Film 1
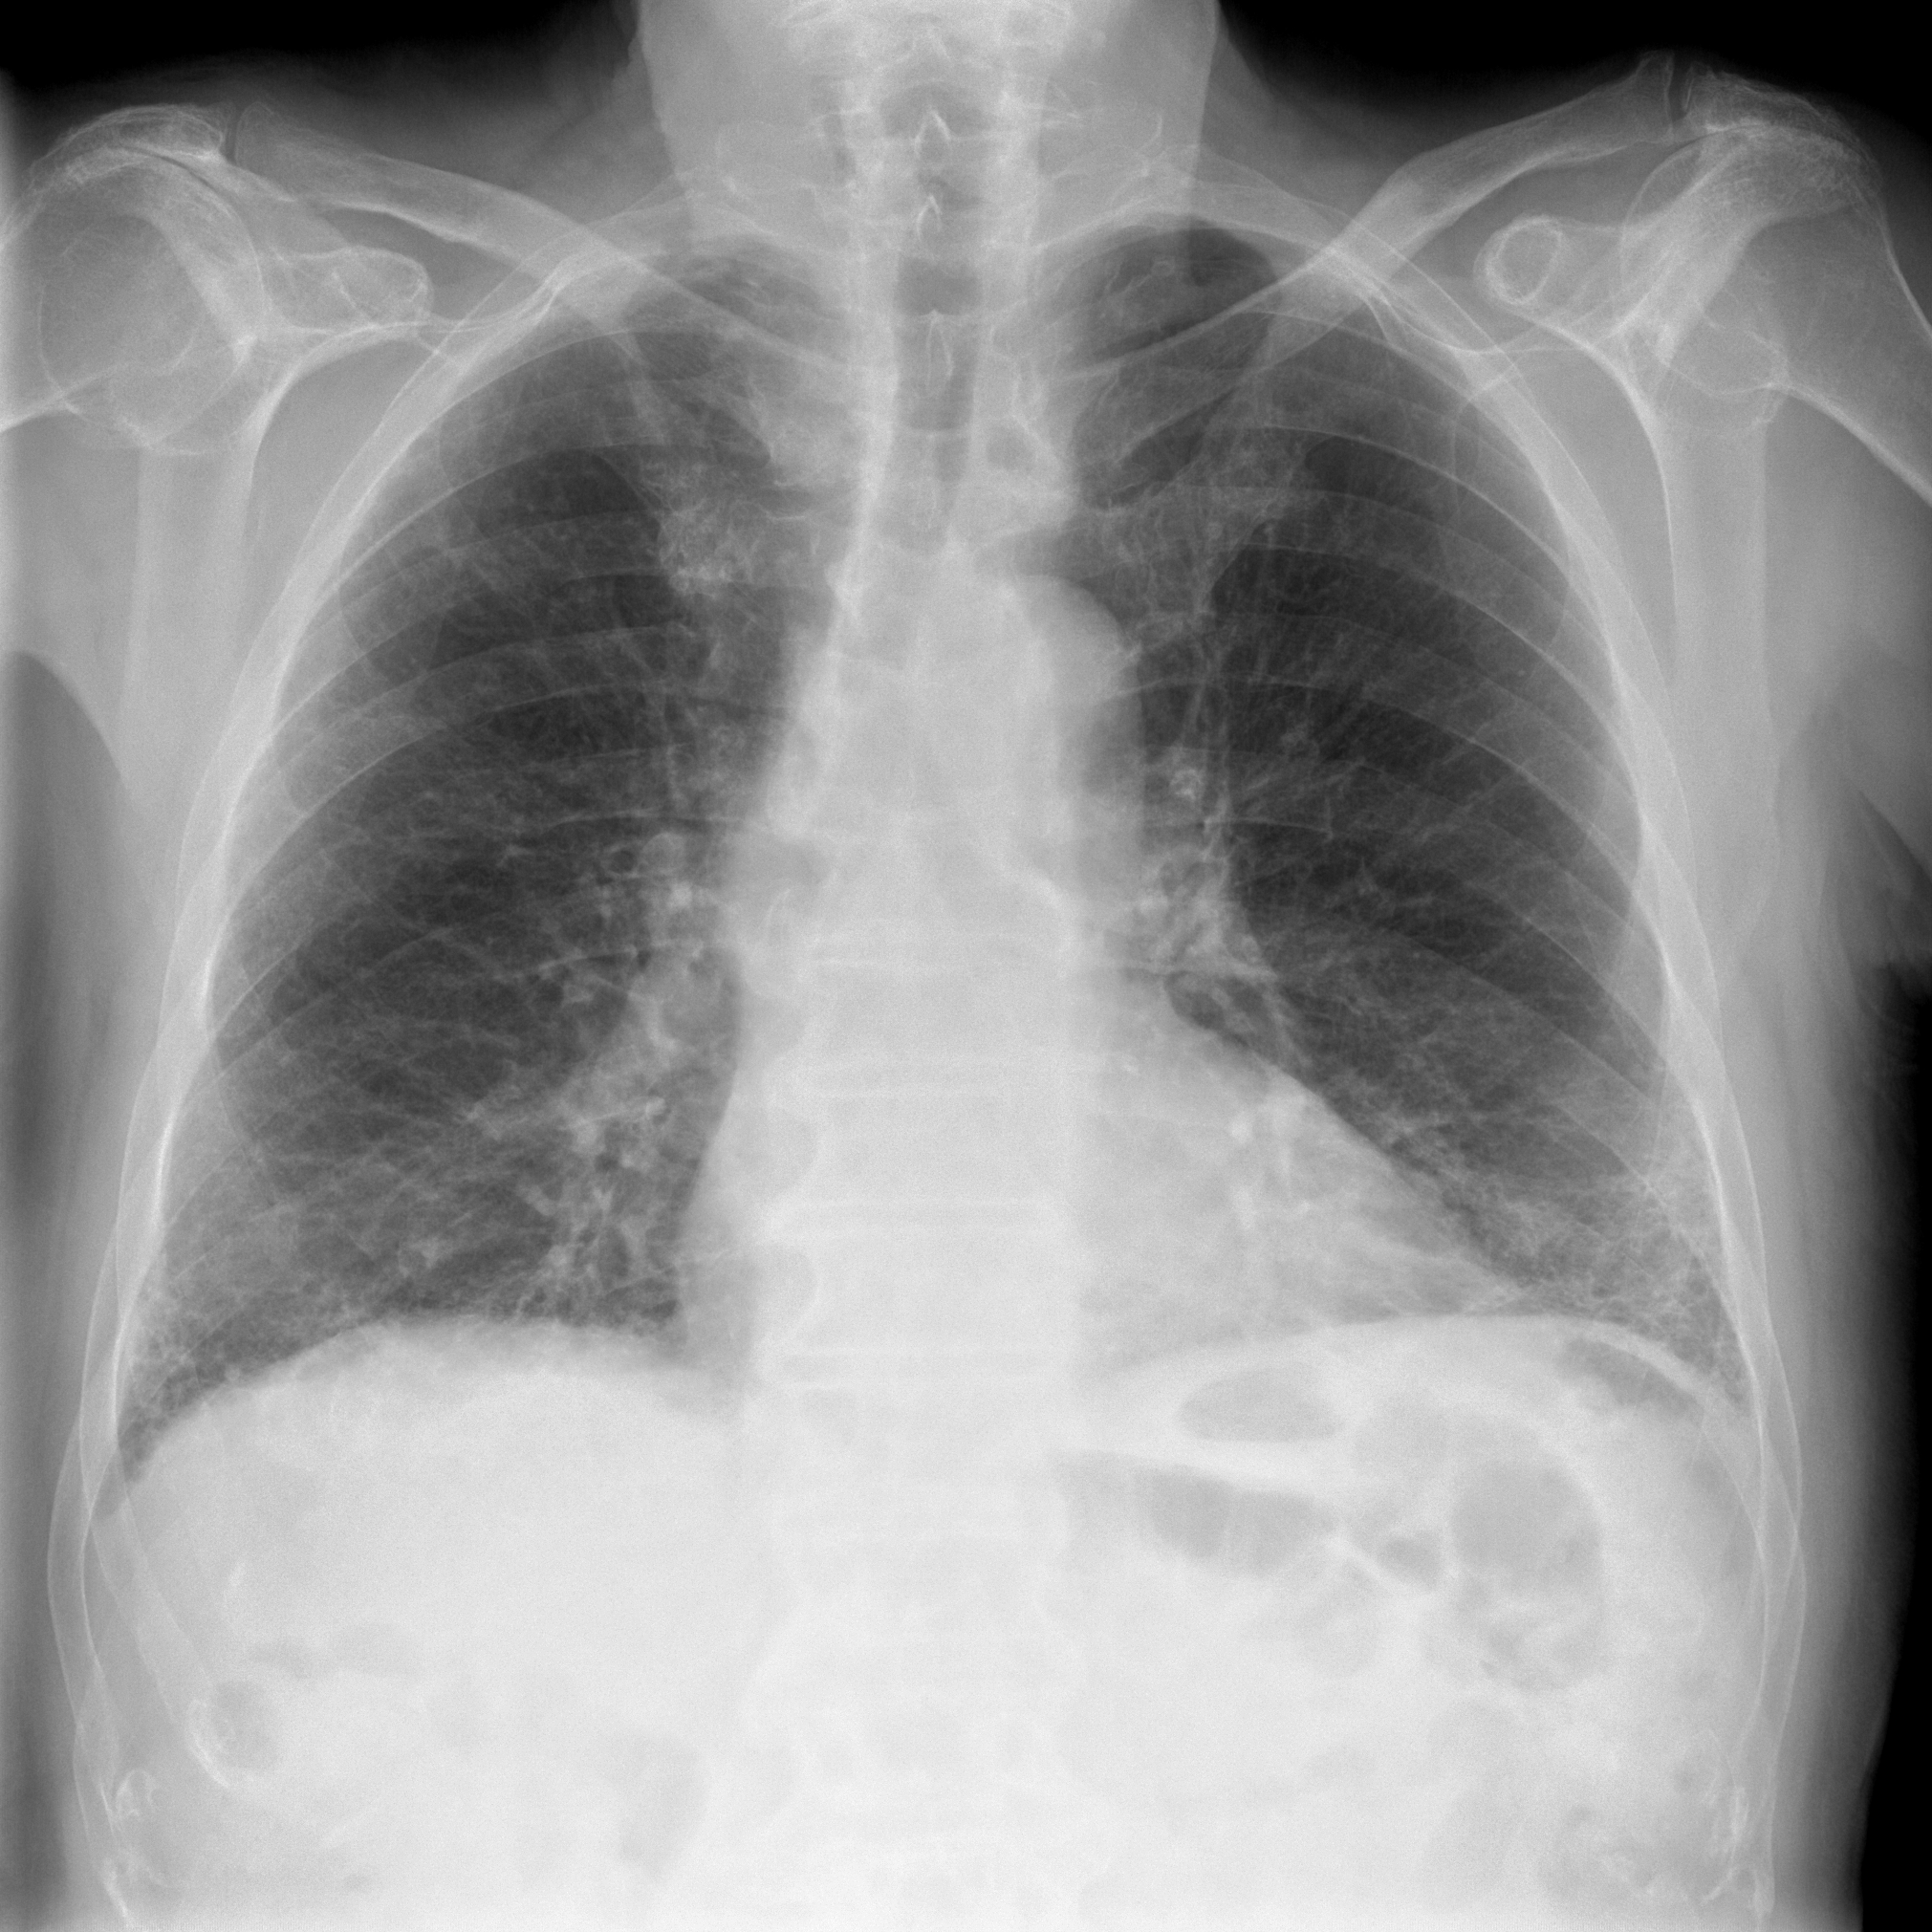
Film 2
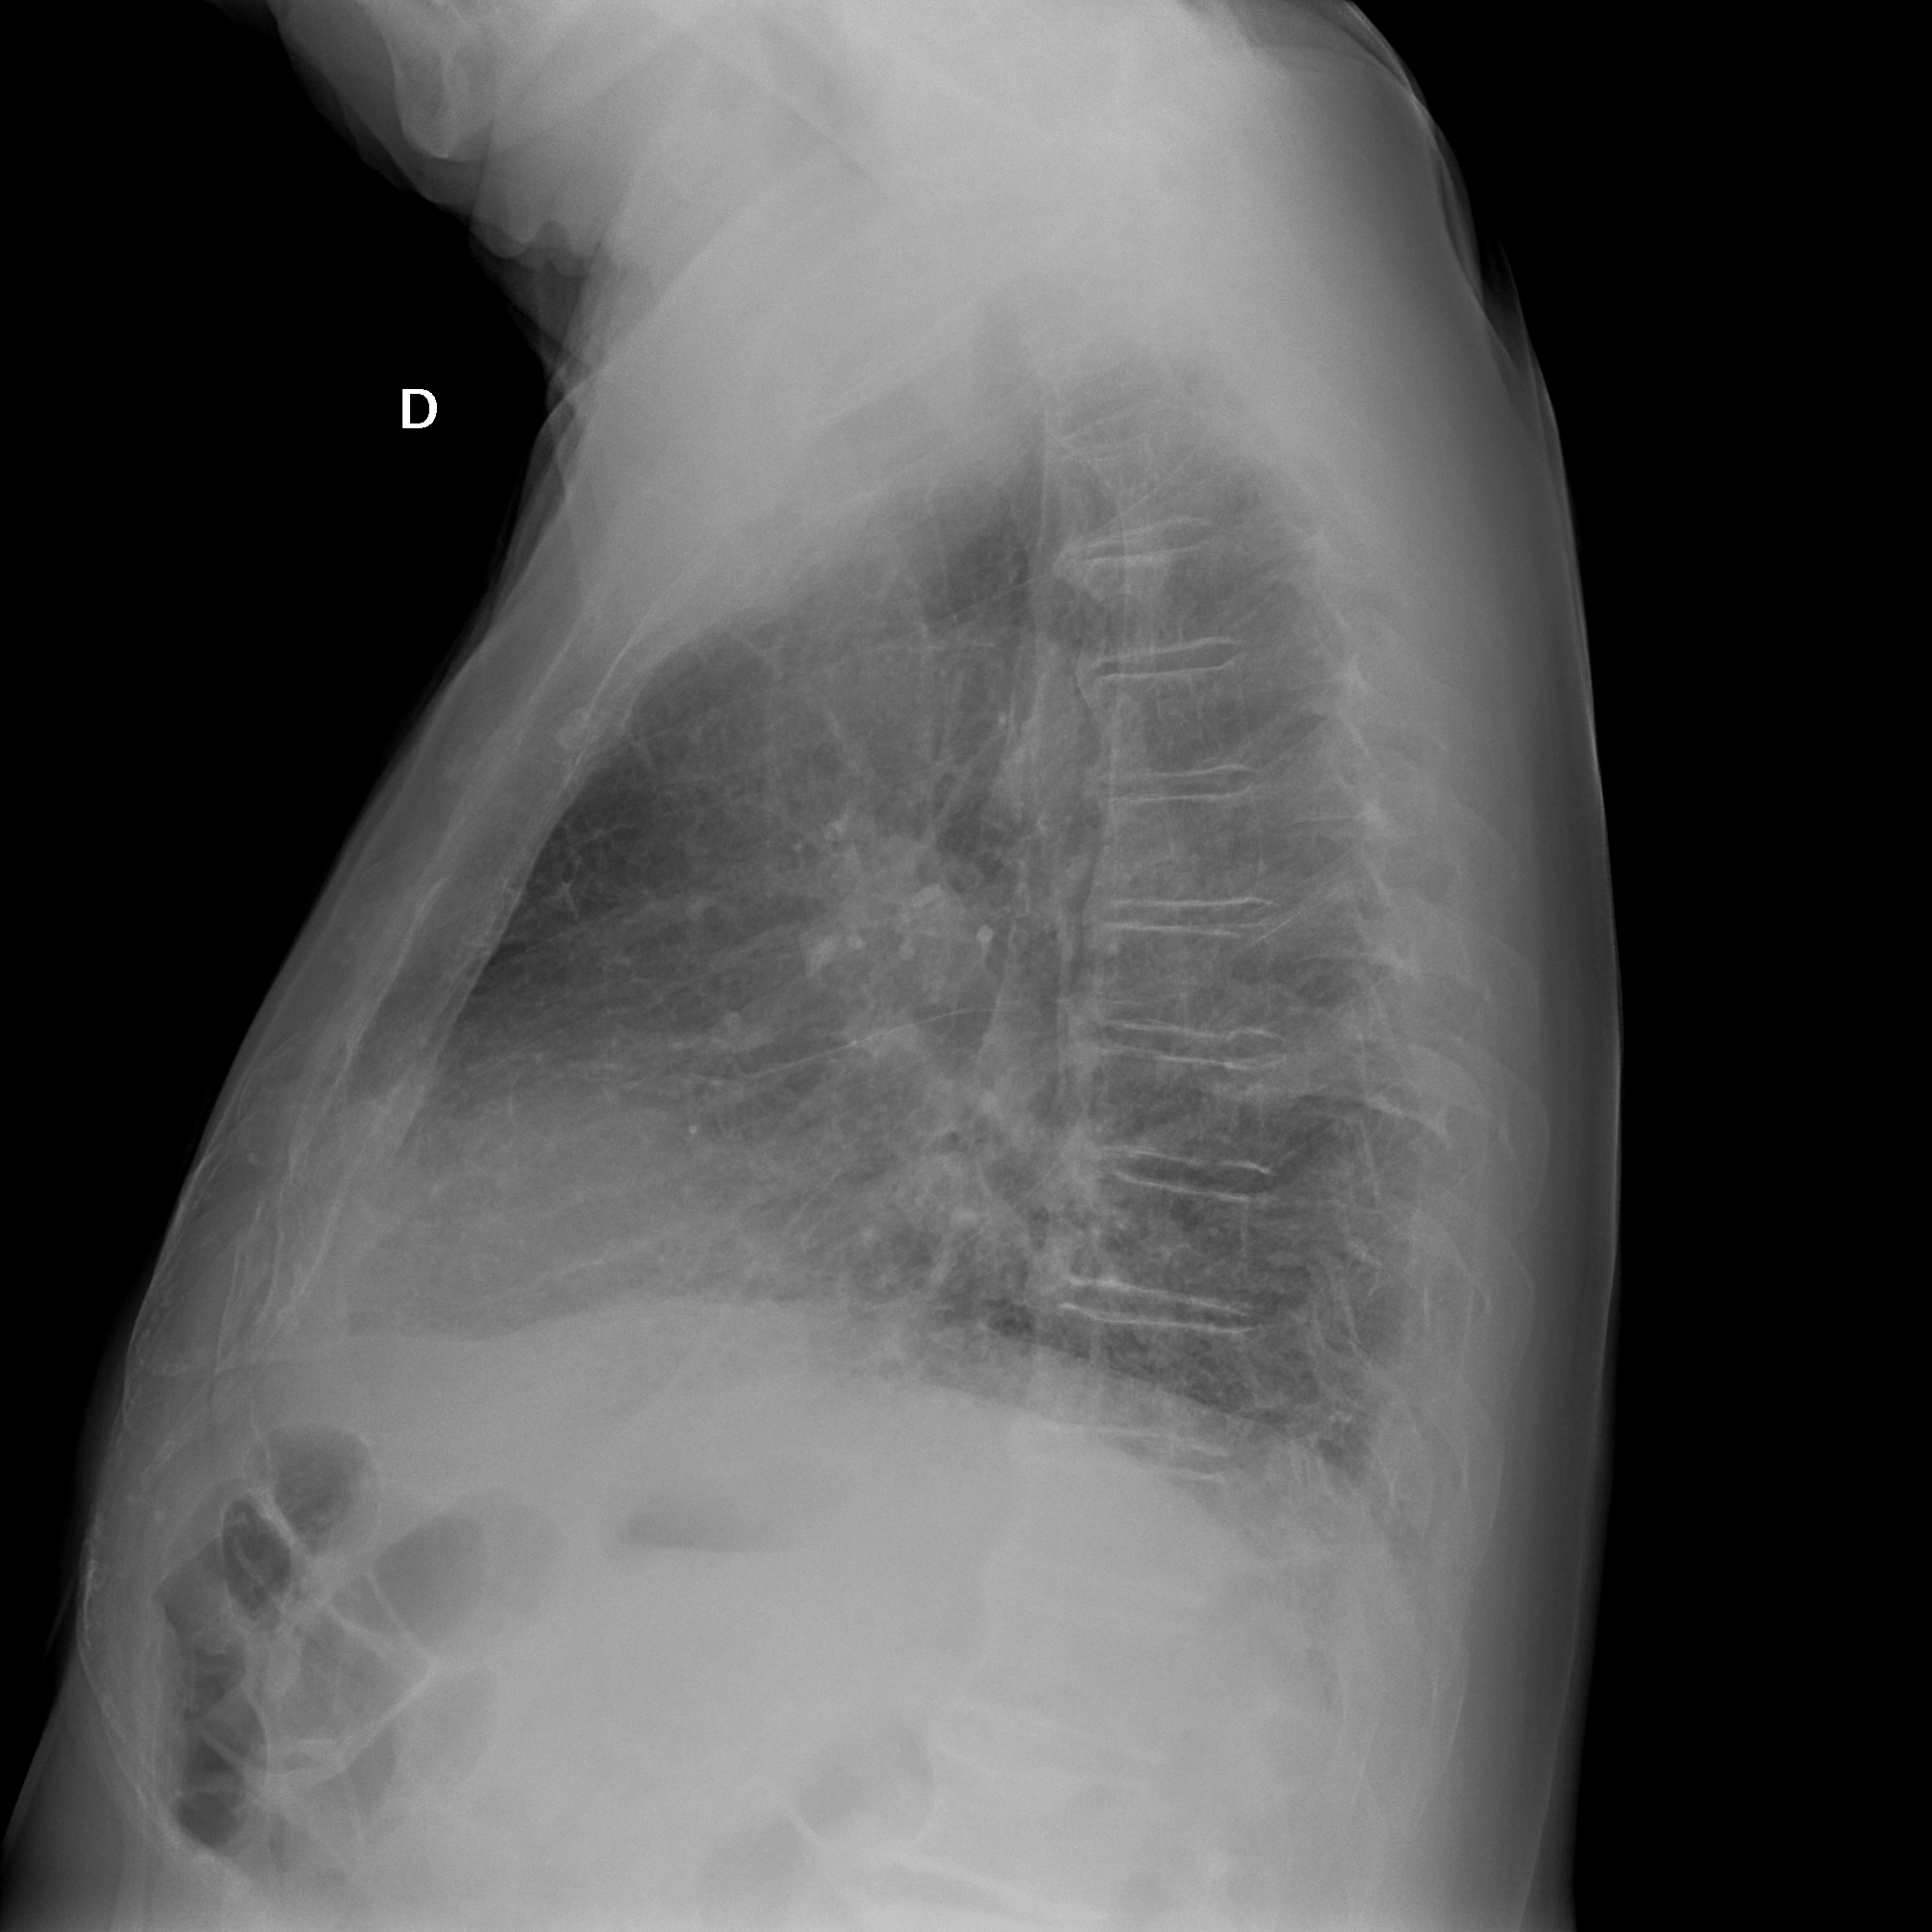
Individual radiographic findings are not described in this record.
Chest X-ray, two images: PA (Film 1), lateral (Film 2).
SARS-CoV-2 swab:
Negative (virus not detected).
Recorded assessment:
Abnormal finding present.